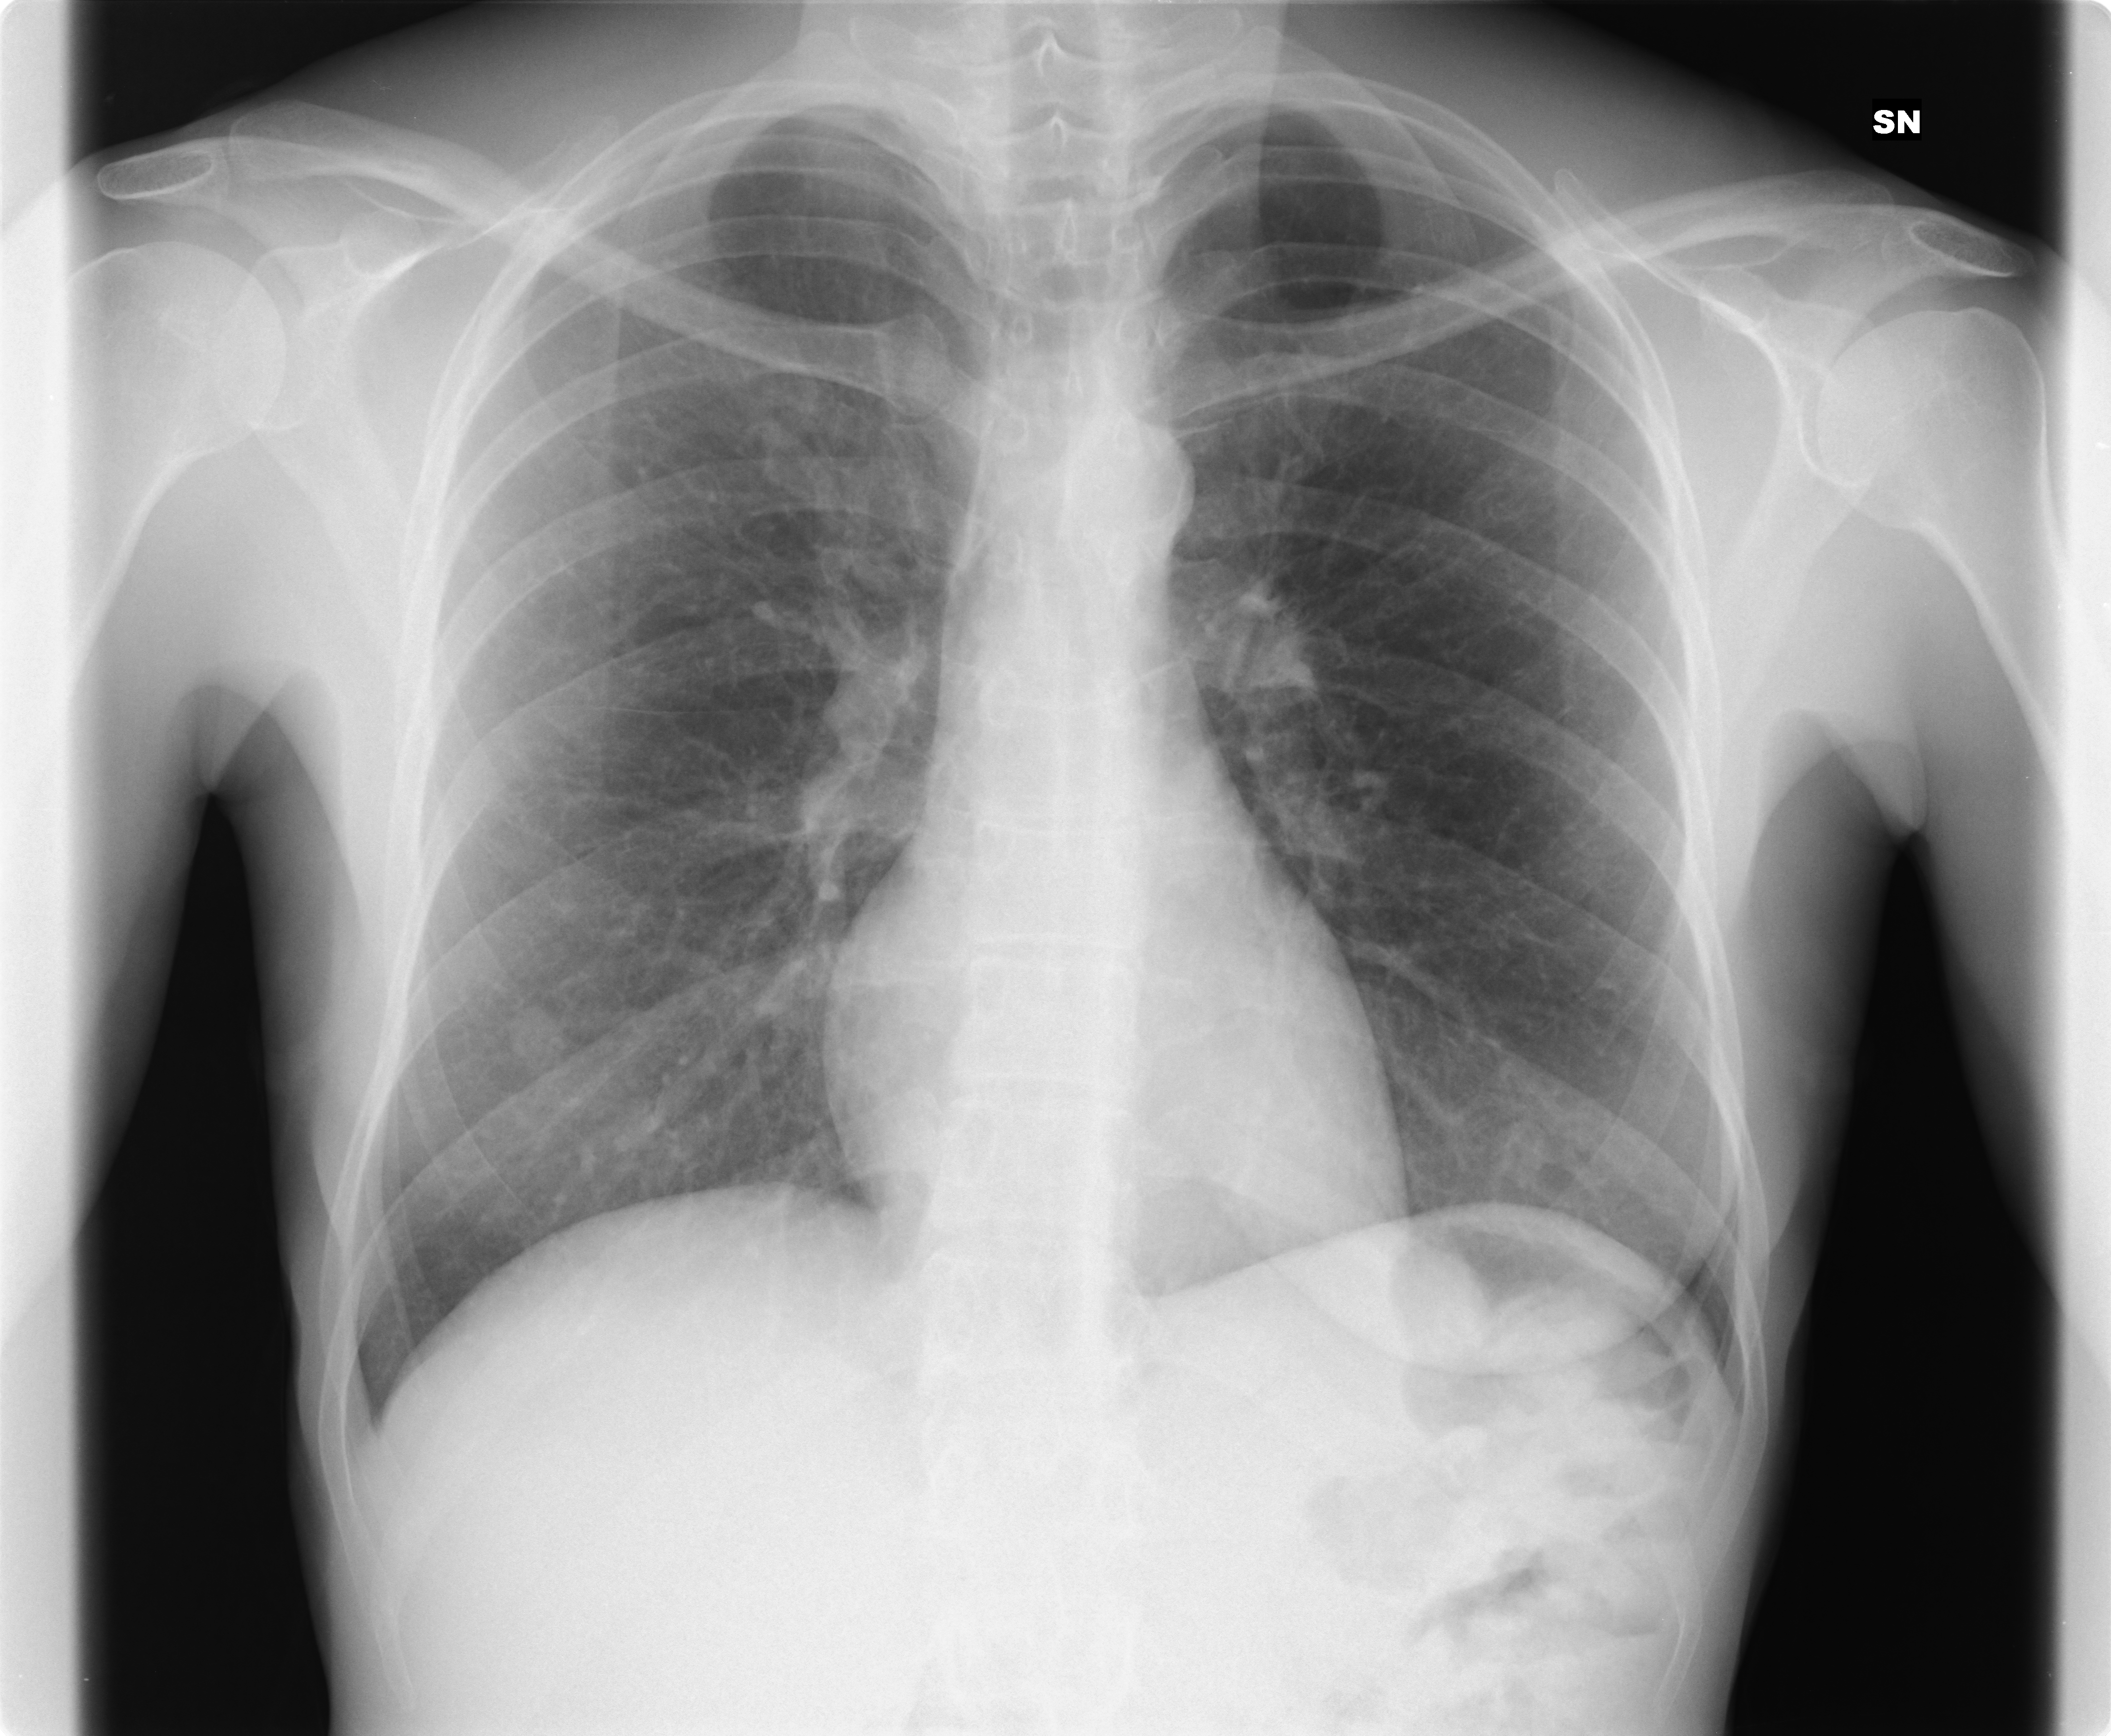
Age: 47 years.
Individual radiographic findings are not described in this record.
{"study": "chest X-ray", "patient_sex": "female", "radiologist_label": "no apparent lung abnormality", "sars_cov_2_swab": "negative"}